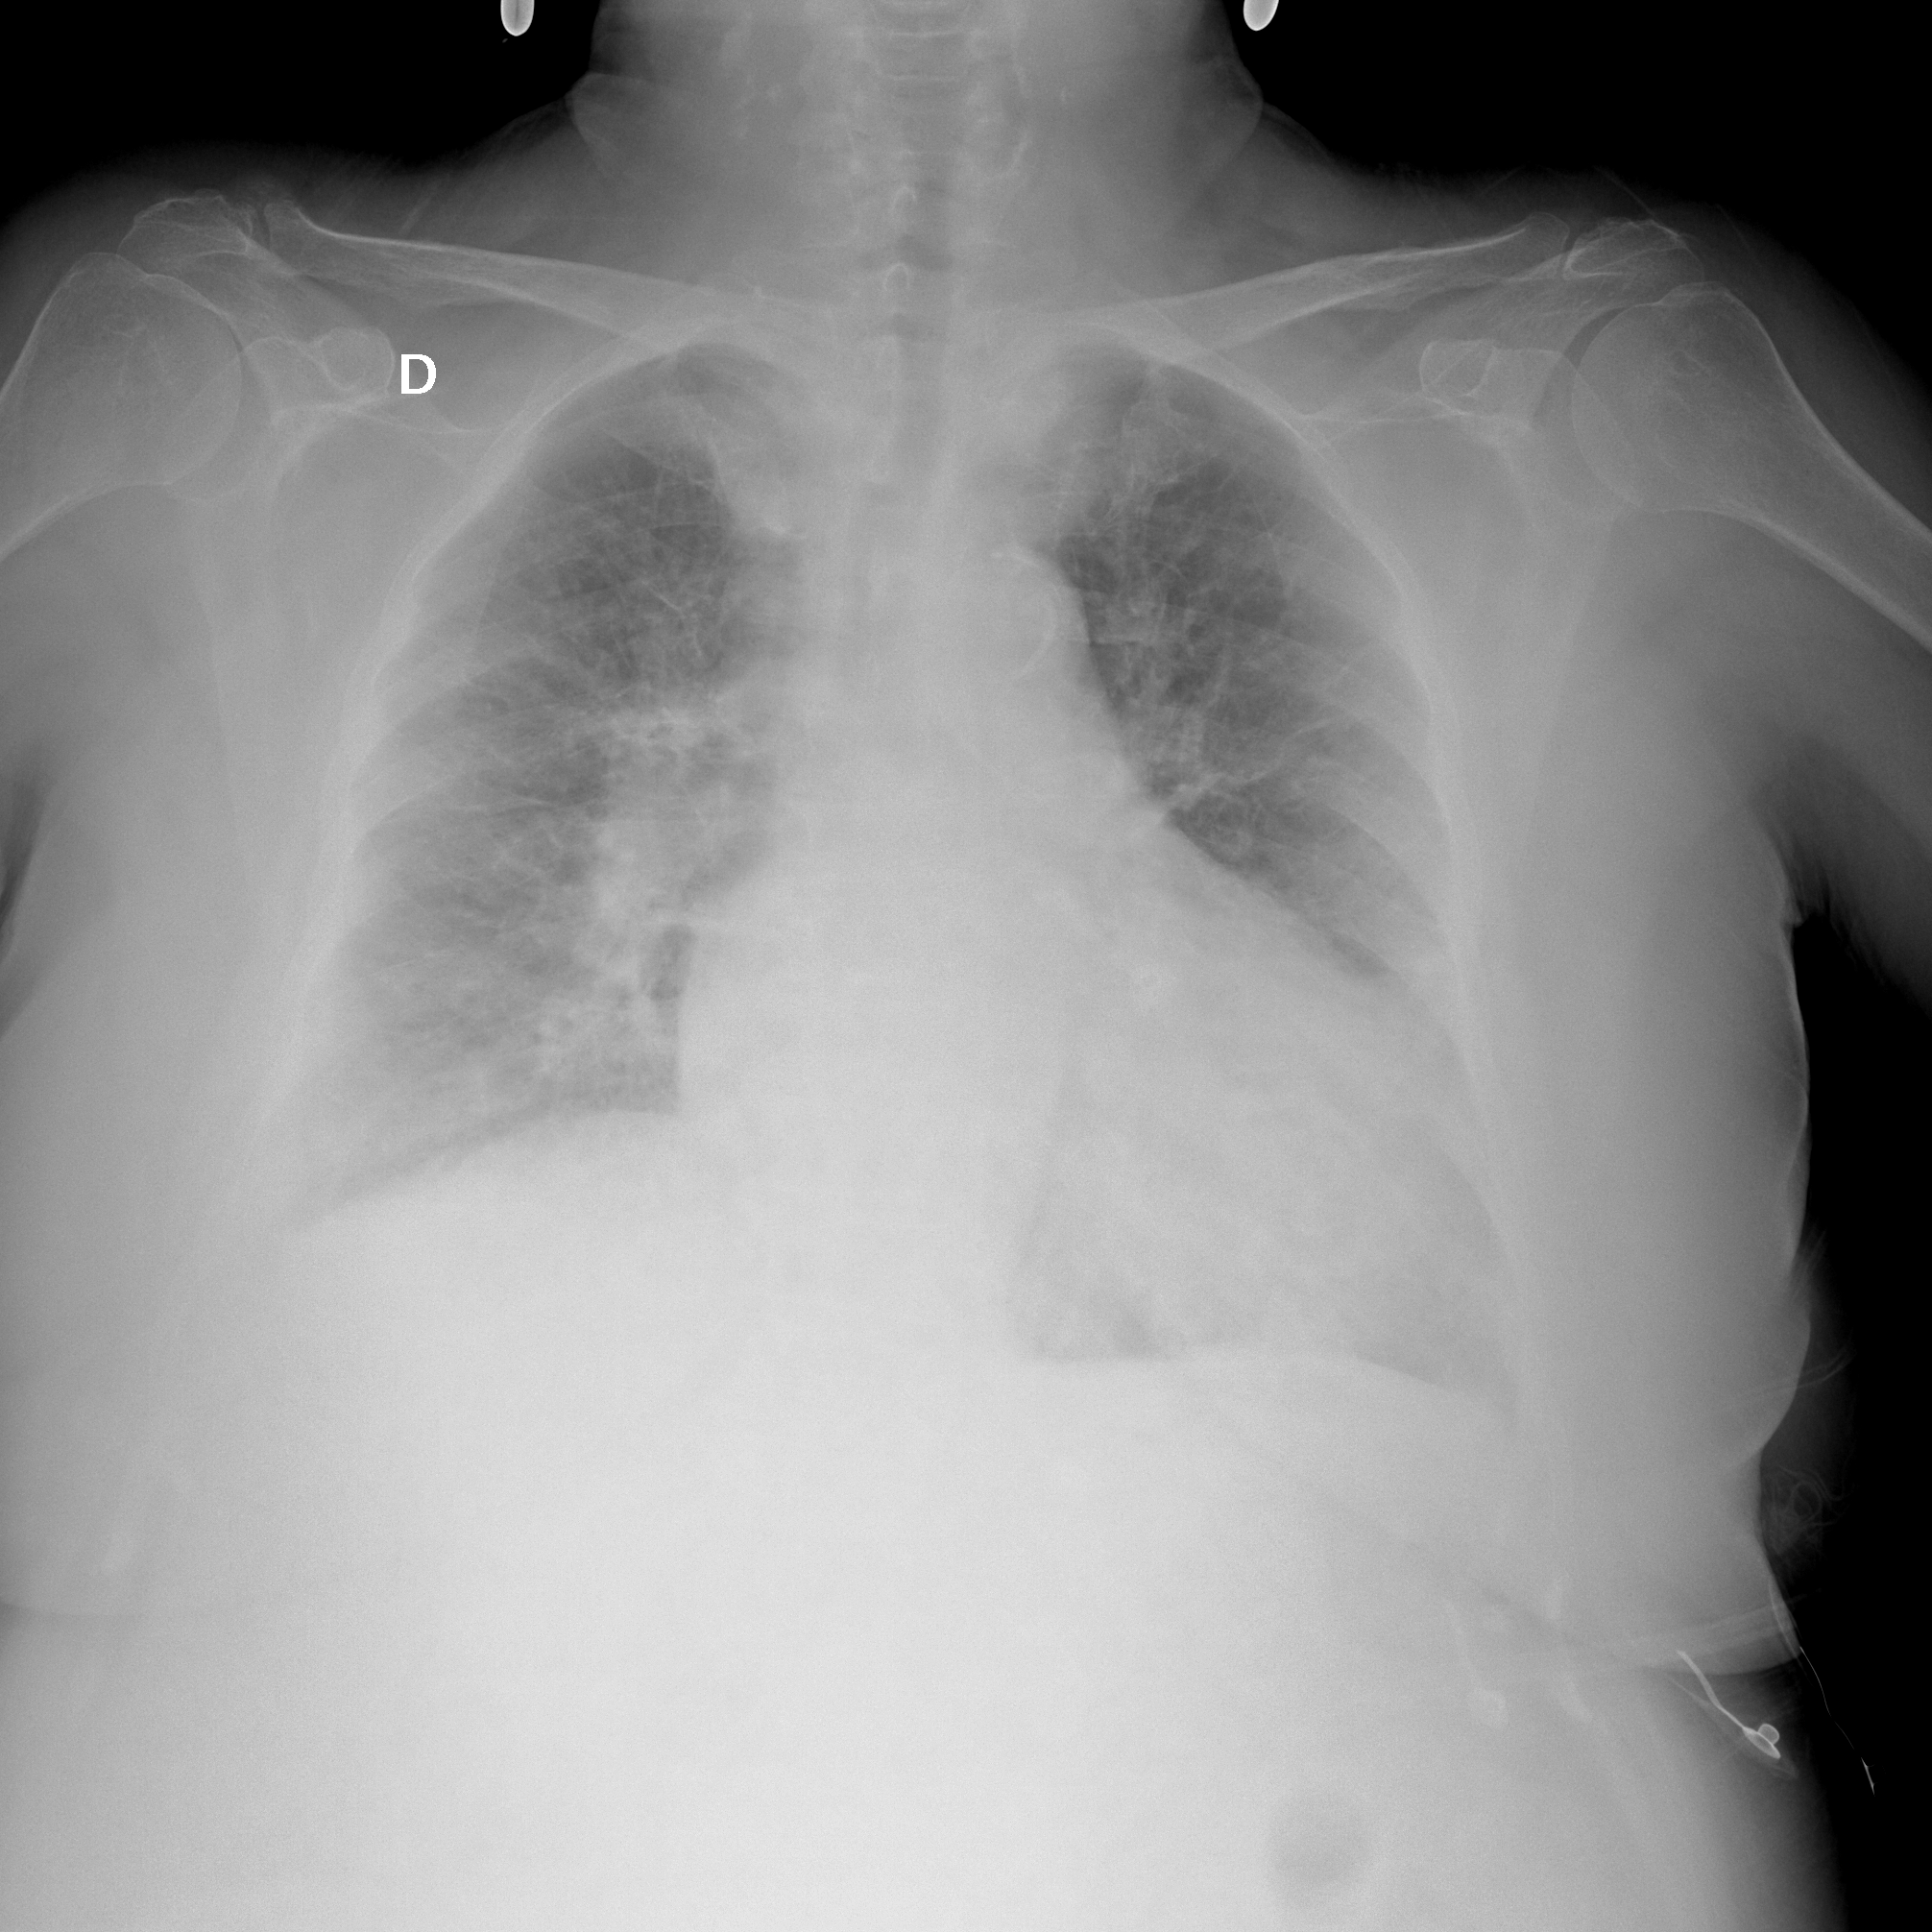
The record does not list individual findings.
This is a chest radiograph in the anteroposterior (AP) projection.
The patient tested negative for COVID-19 on a nasopharyngeal swab.
The examination was classed as showing a radiological finding.